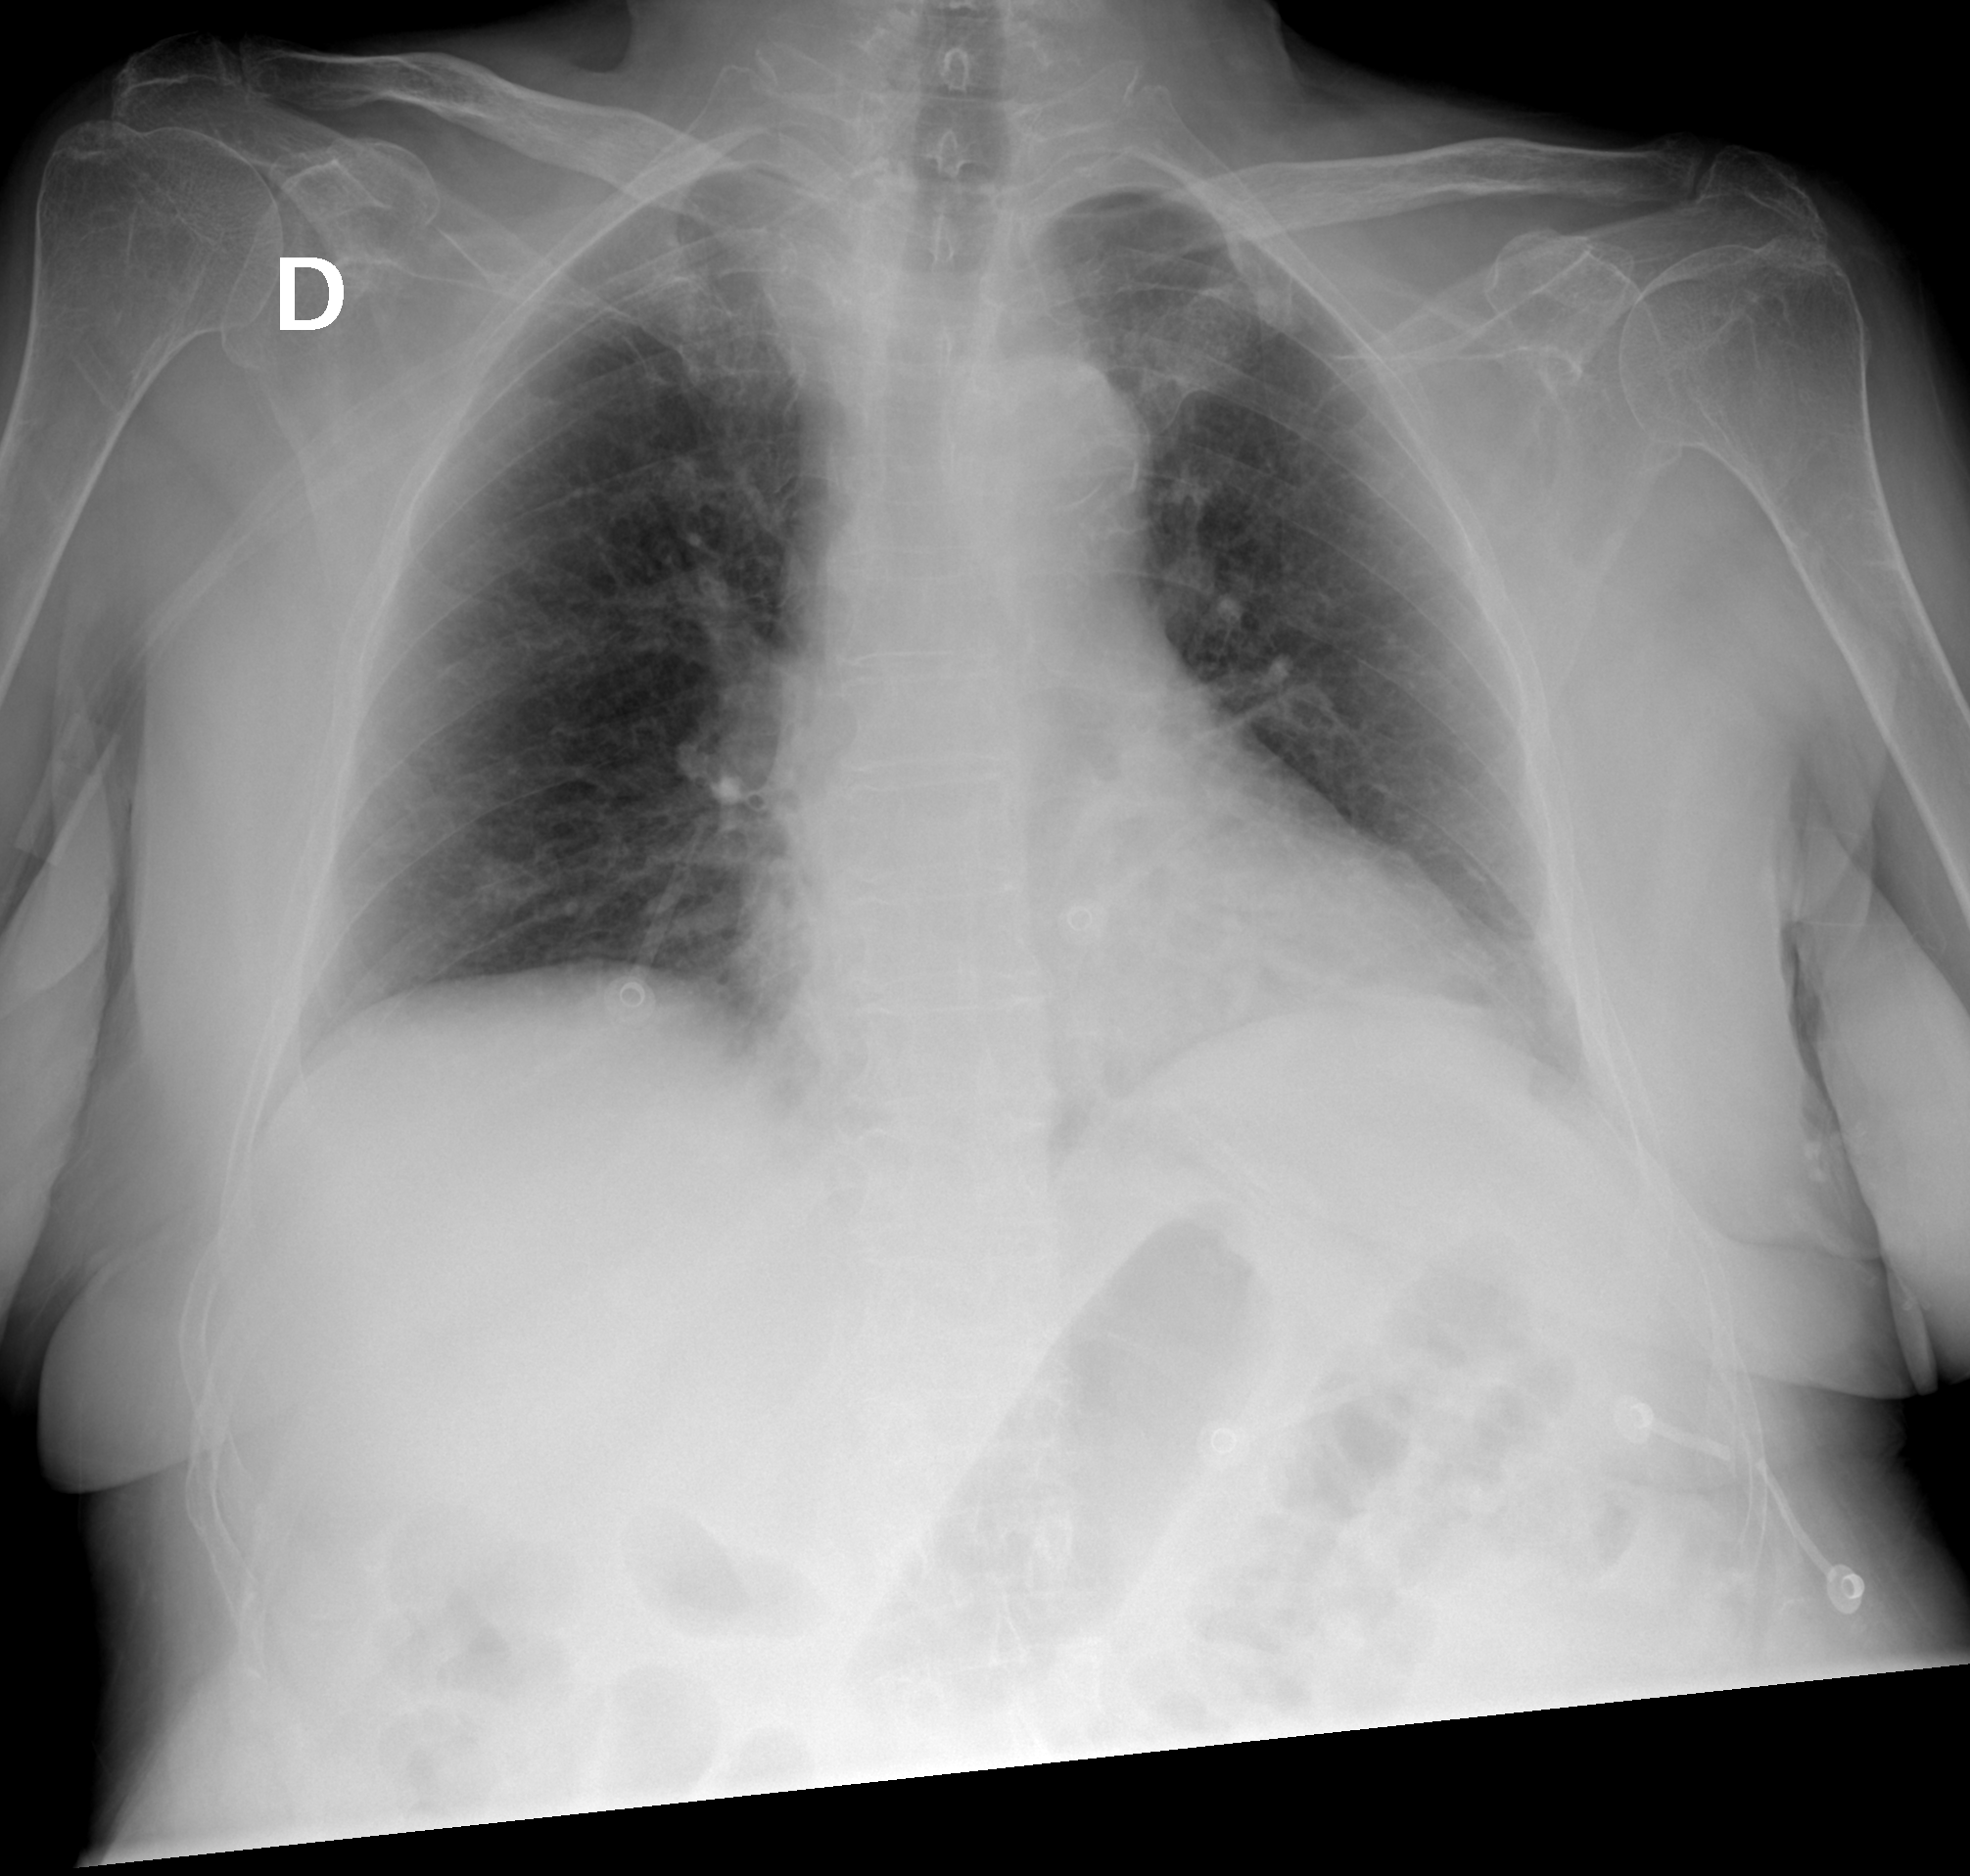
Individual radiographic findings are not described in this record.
Plain film of the chest, AP view.
The patient's COVID-19 swab test came back positive.